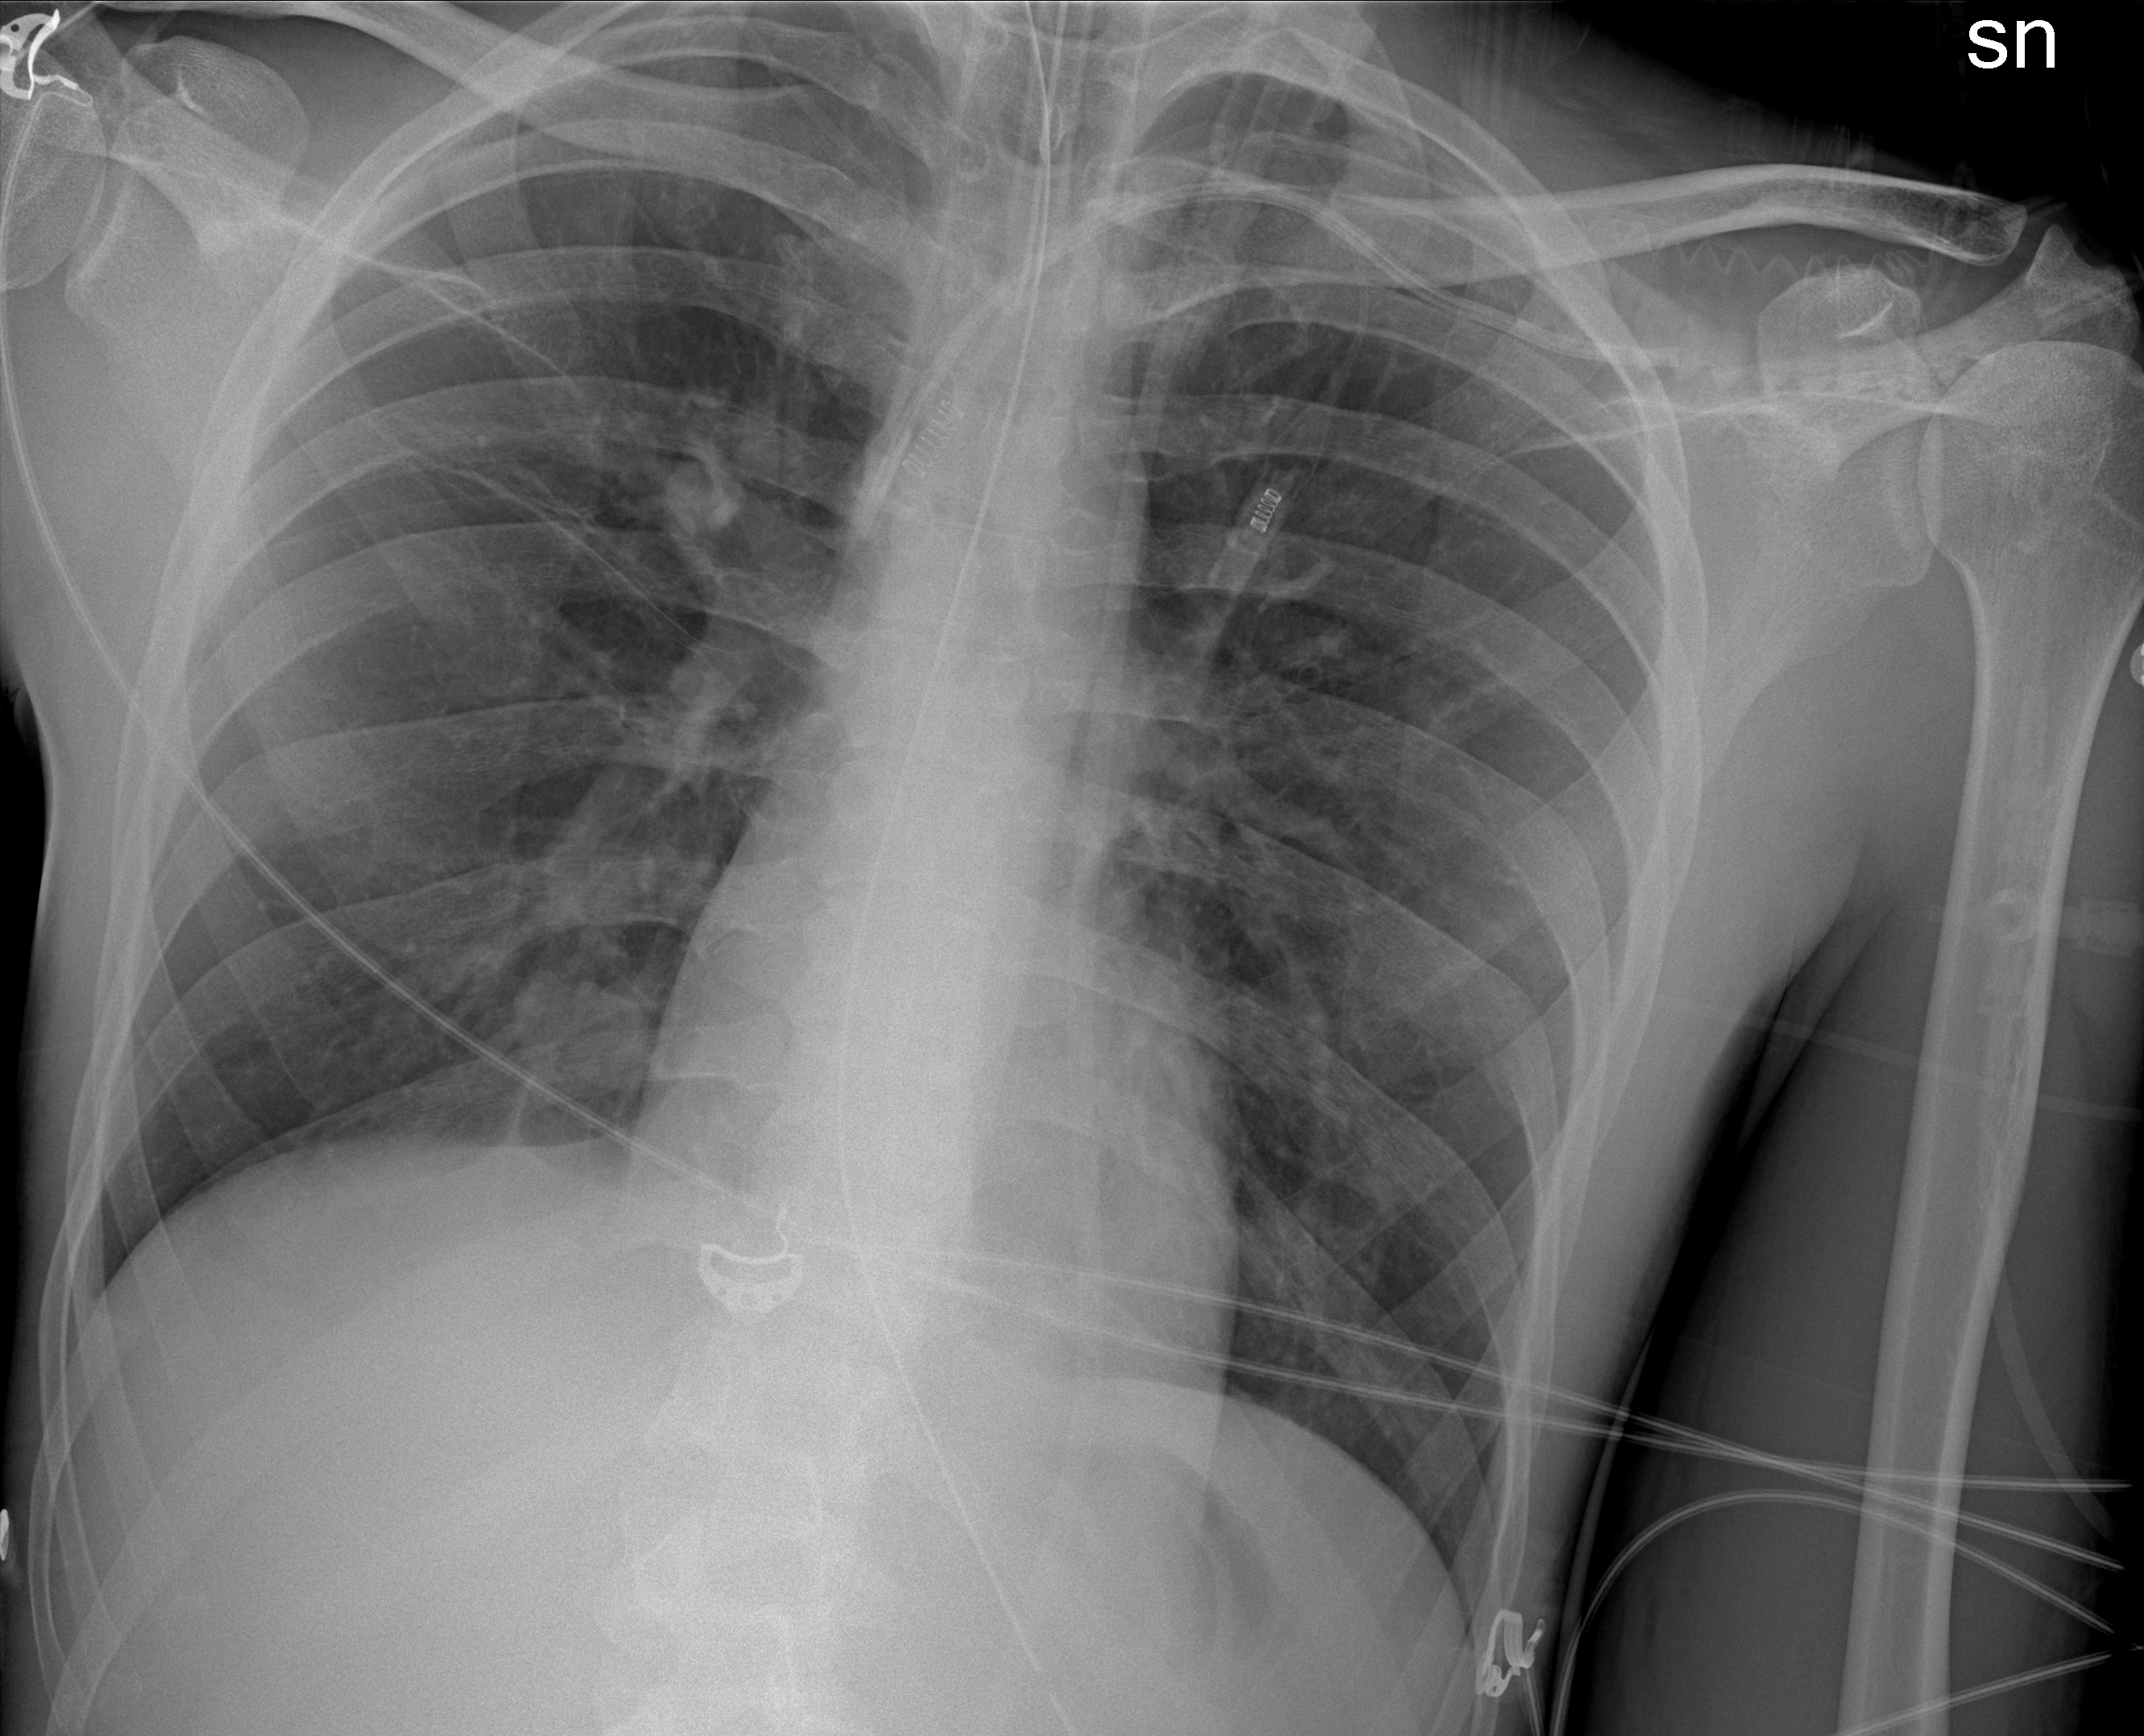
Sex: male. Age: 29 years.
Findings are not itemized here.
This is a chest radiograph in the AP (anteroposterior) projection.
On radiologist review, no apparent lung pathology was seen.
The patient tested positive for COVID-19 on a nasopharyngeal swab.